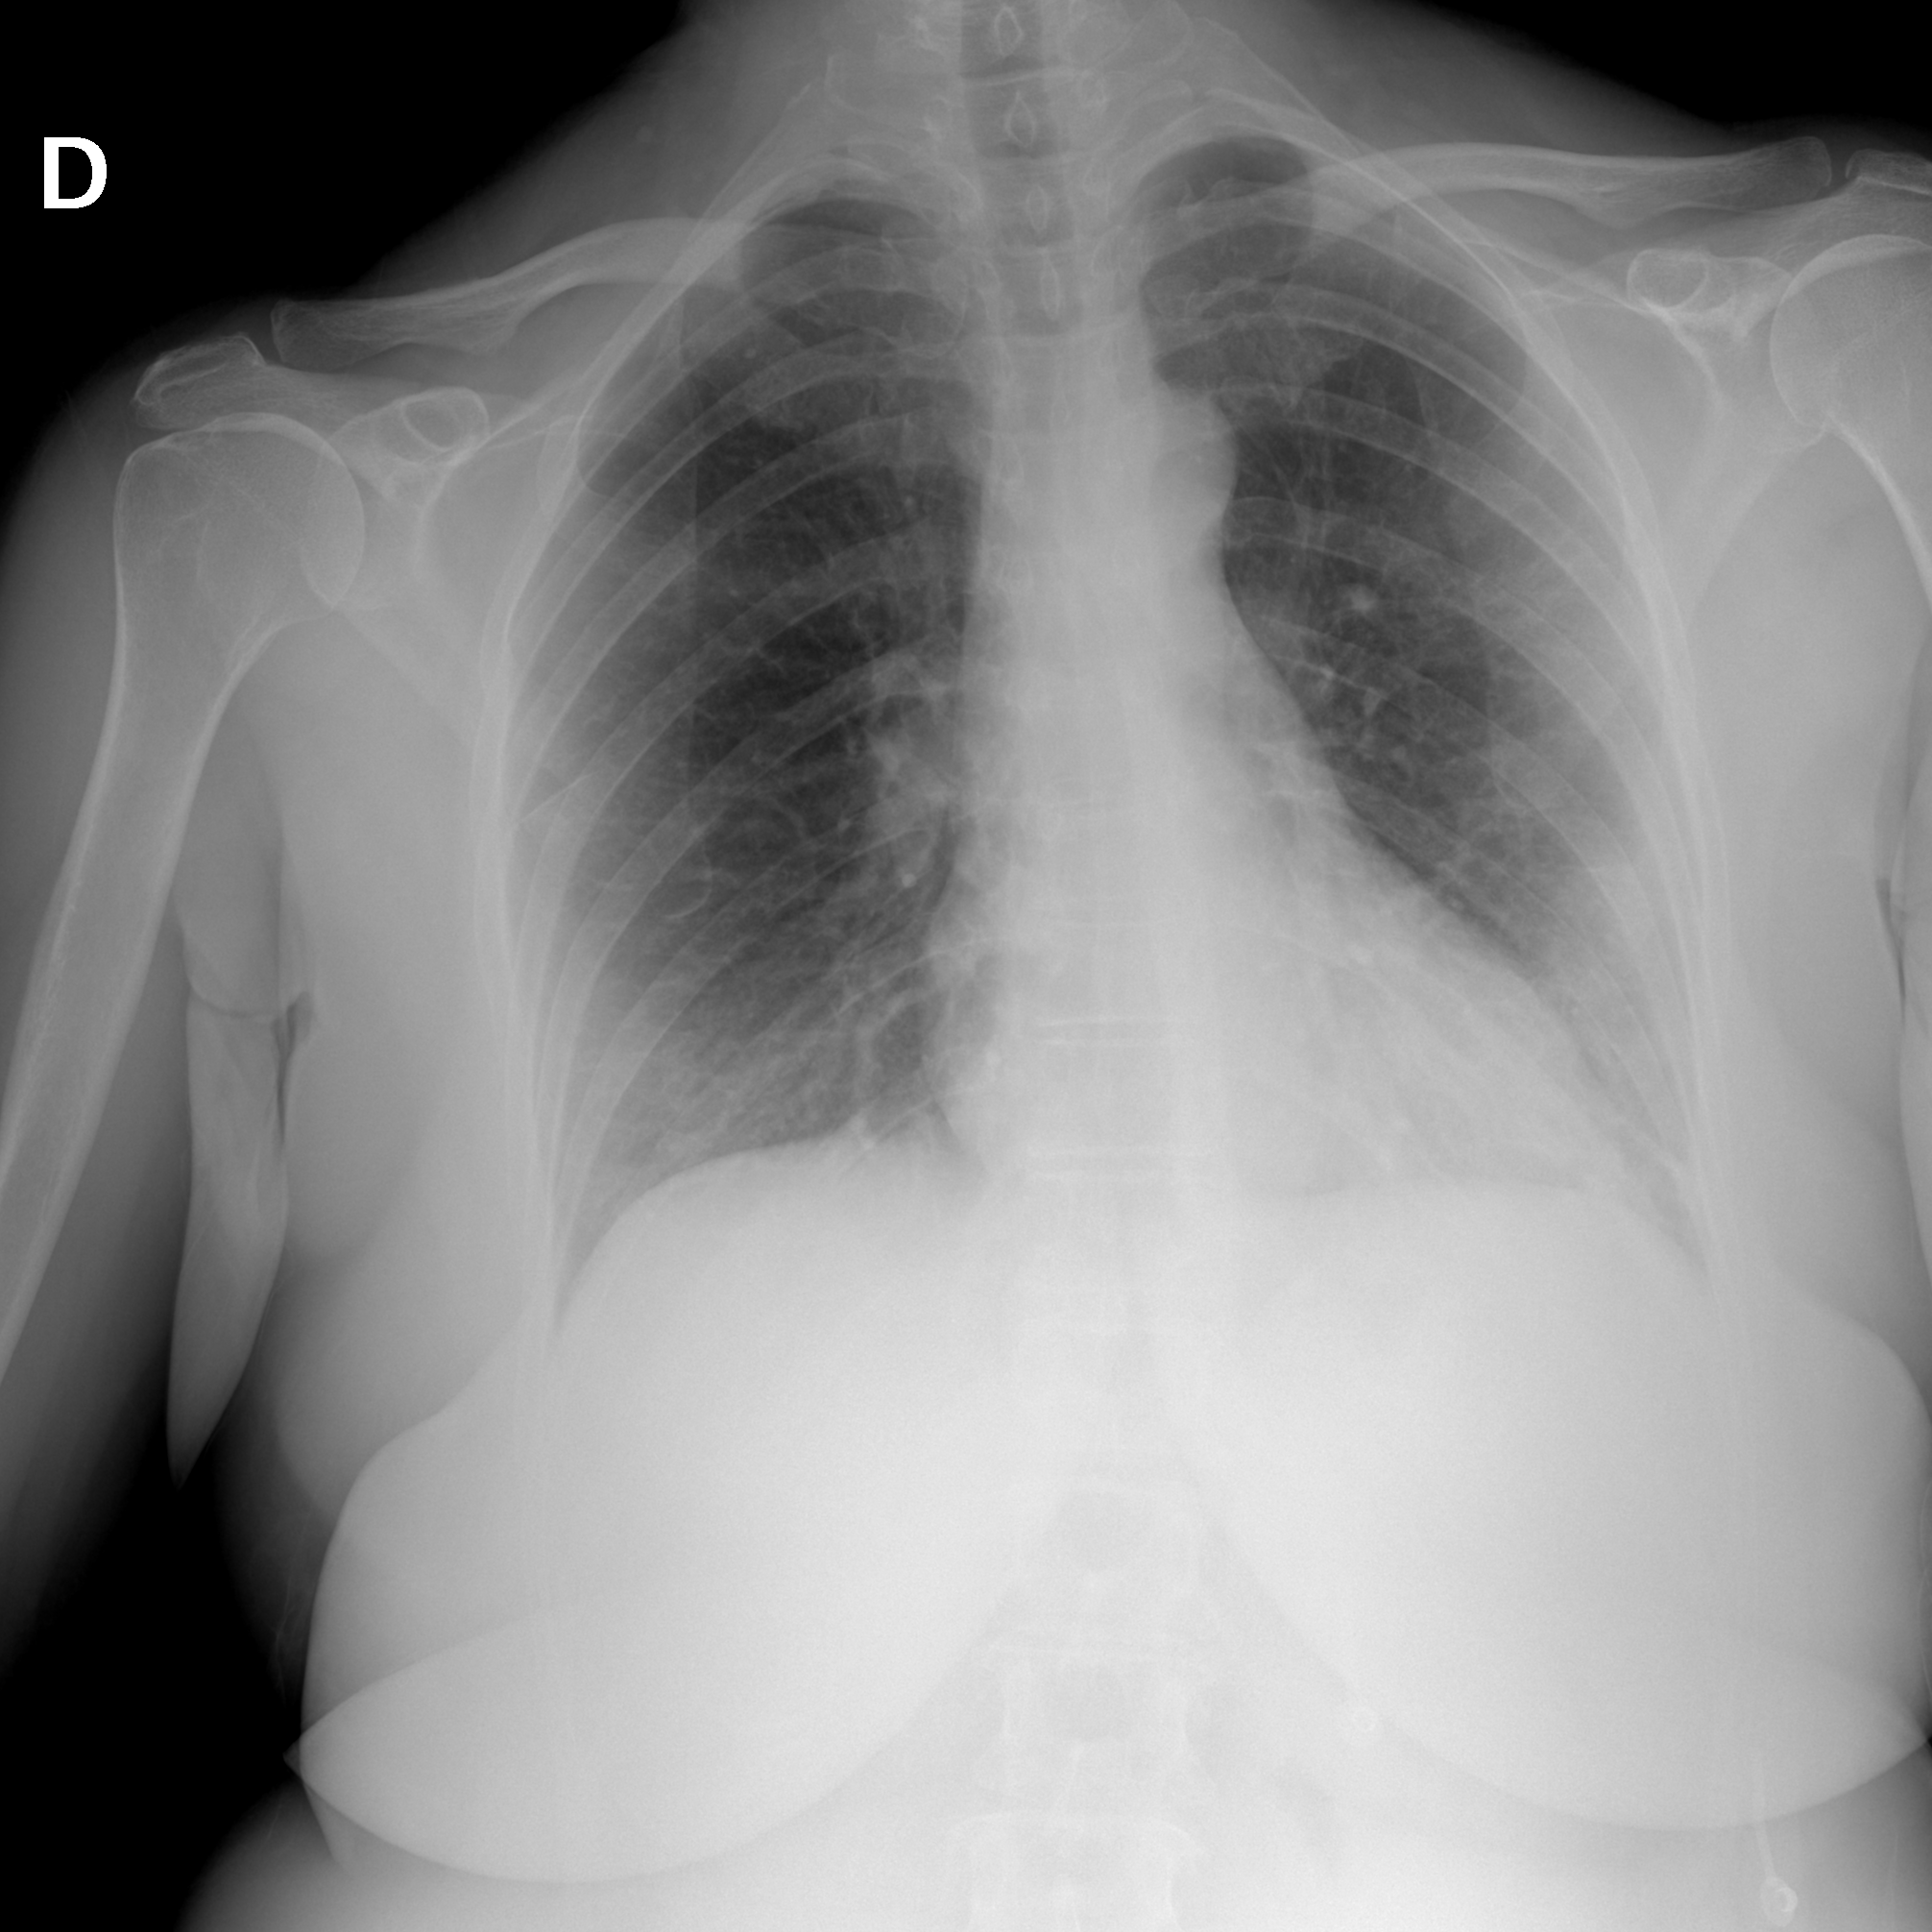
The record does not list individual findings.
Study: CXR
SARS-CoV-2 swab result: positive